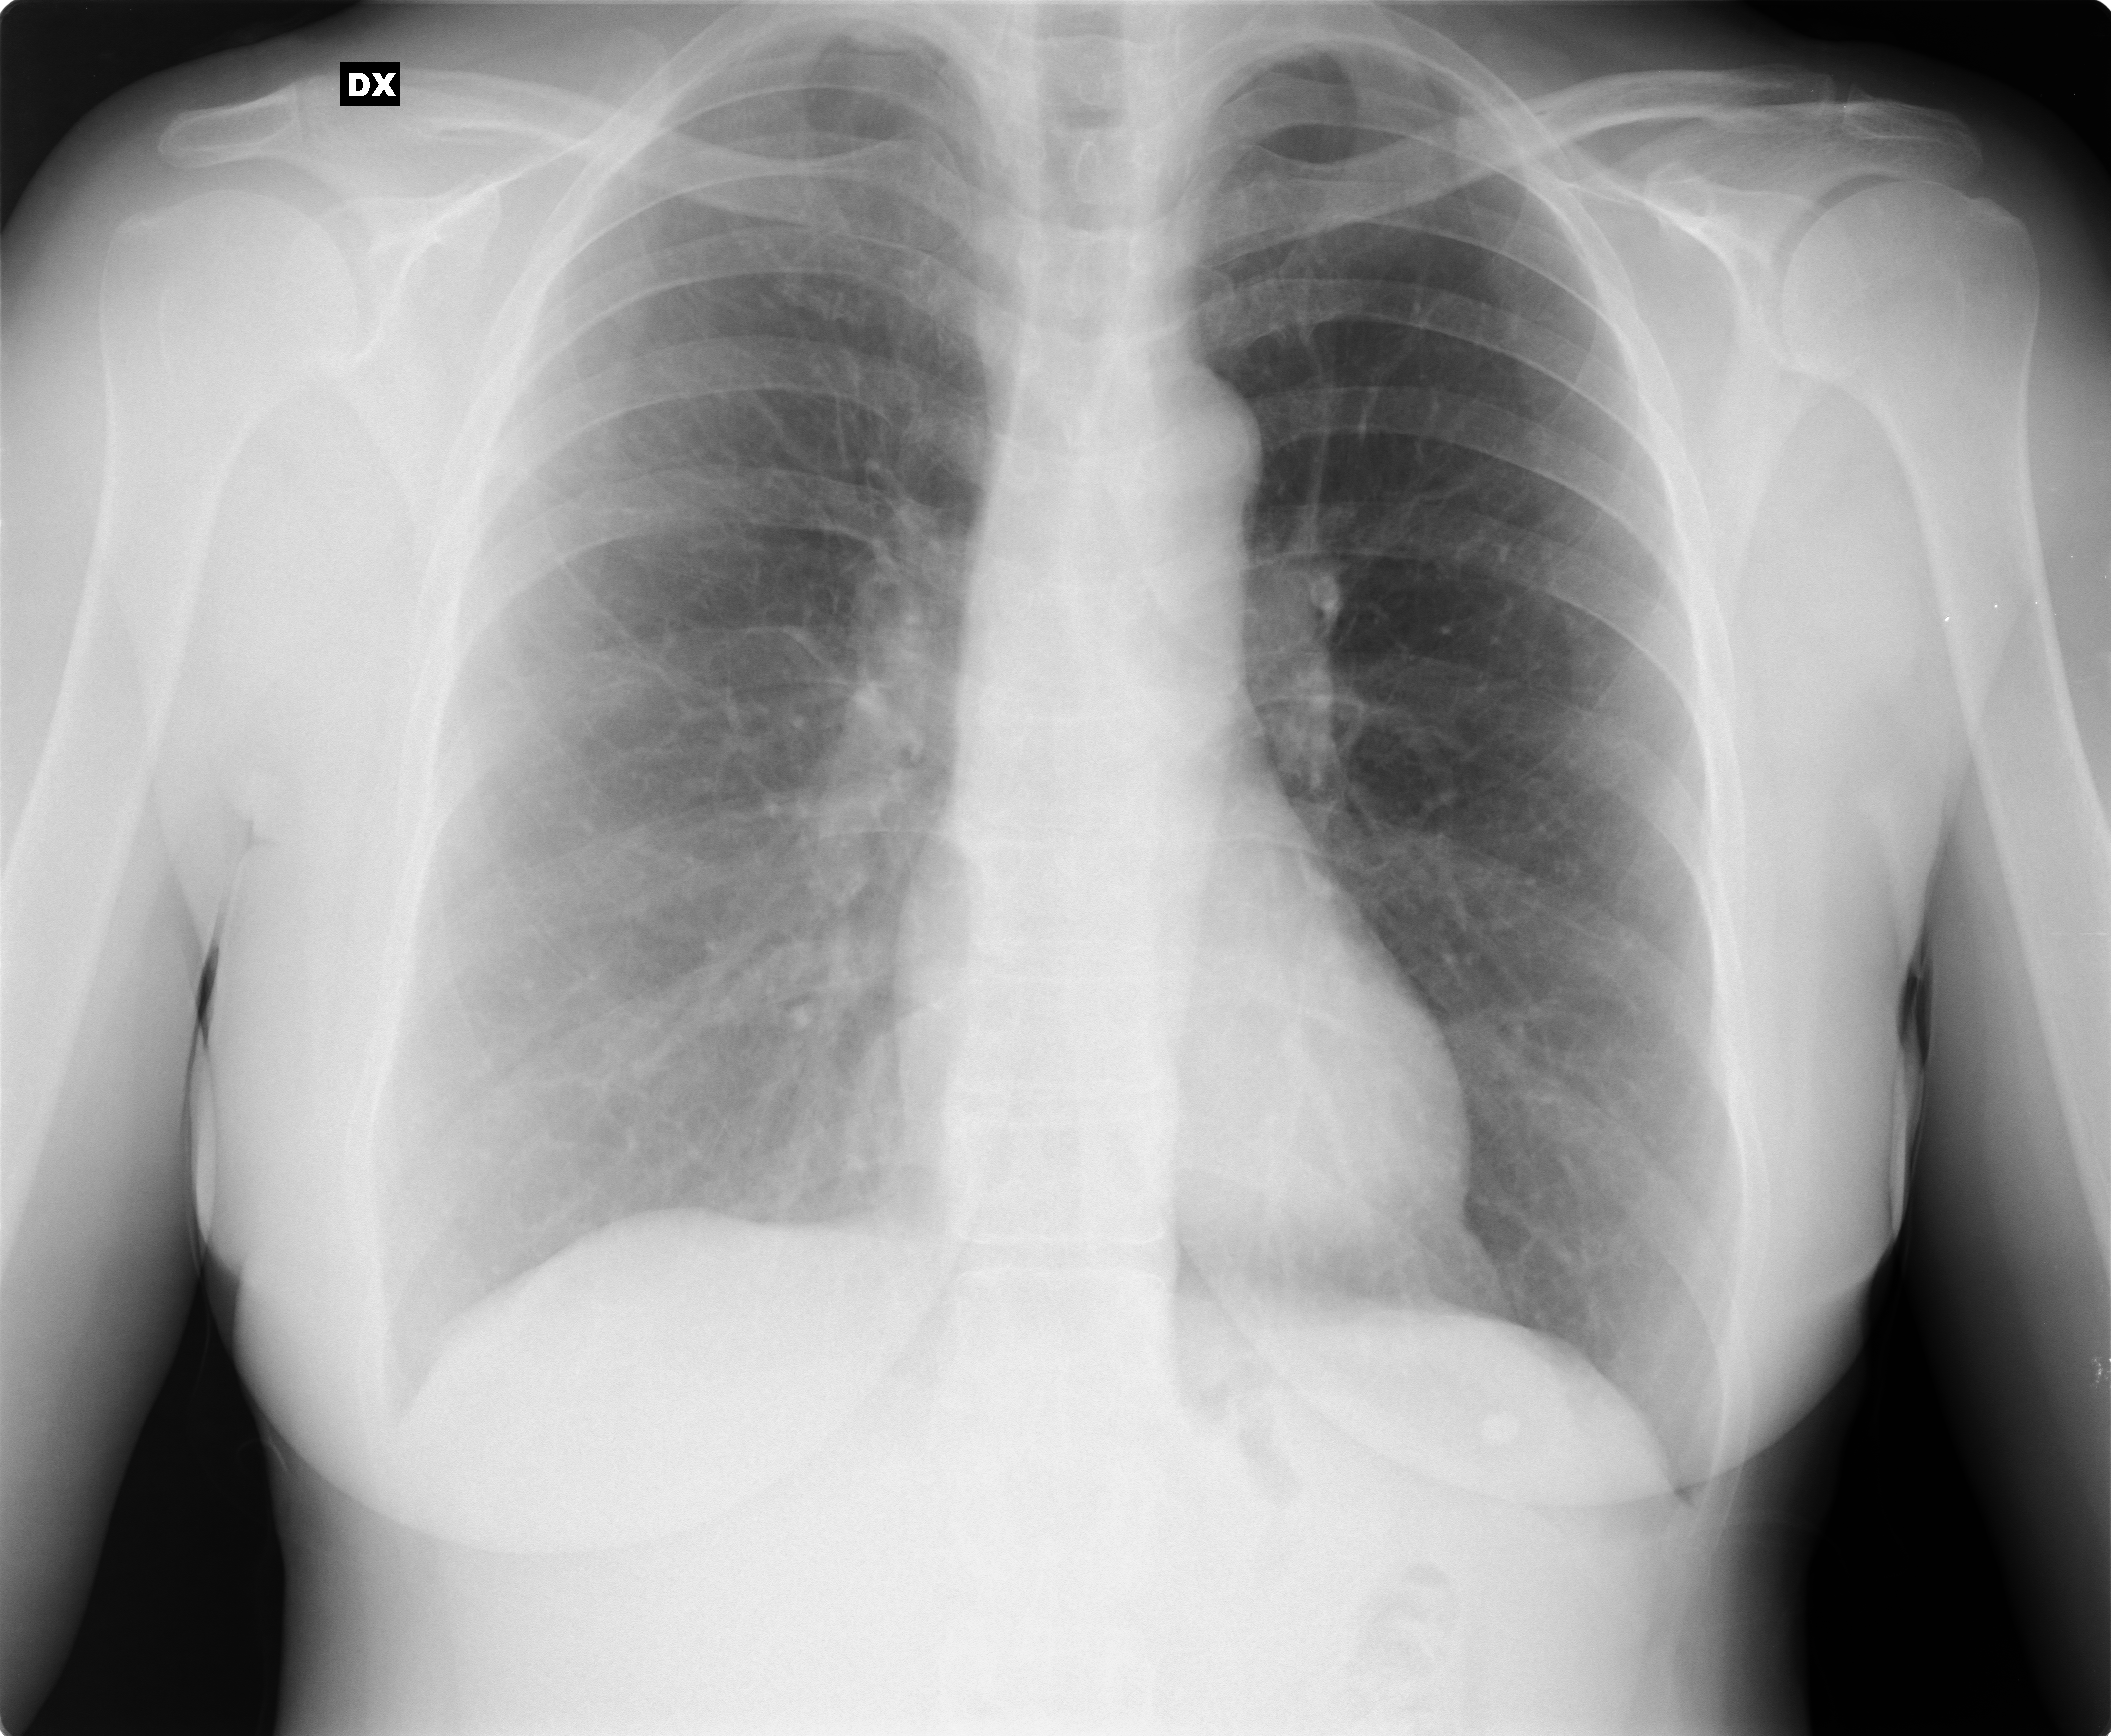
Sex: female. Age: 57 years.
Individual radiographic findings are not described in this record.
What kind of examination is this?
Chest X-ray (CXR).
A nasopharyngeal swab confirmed SARS-CoV-2 infection in this patient.
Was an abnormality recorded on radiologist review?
No. Radiologists classed the examination as showing no apparent lung pathology.